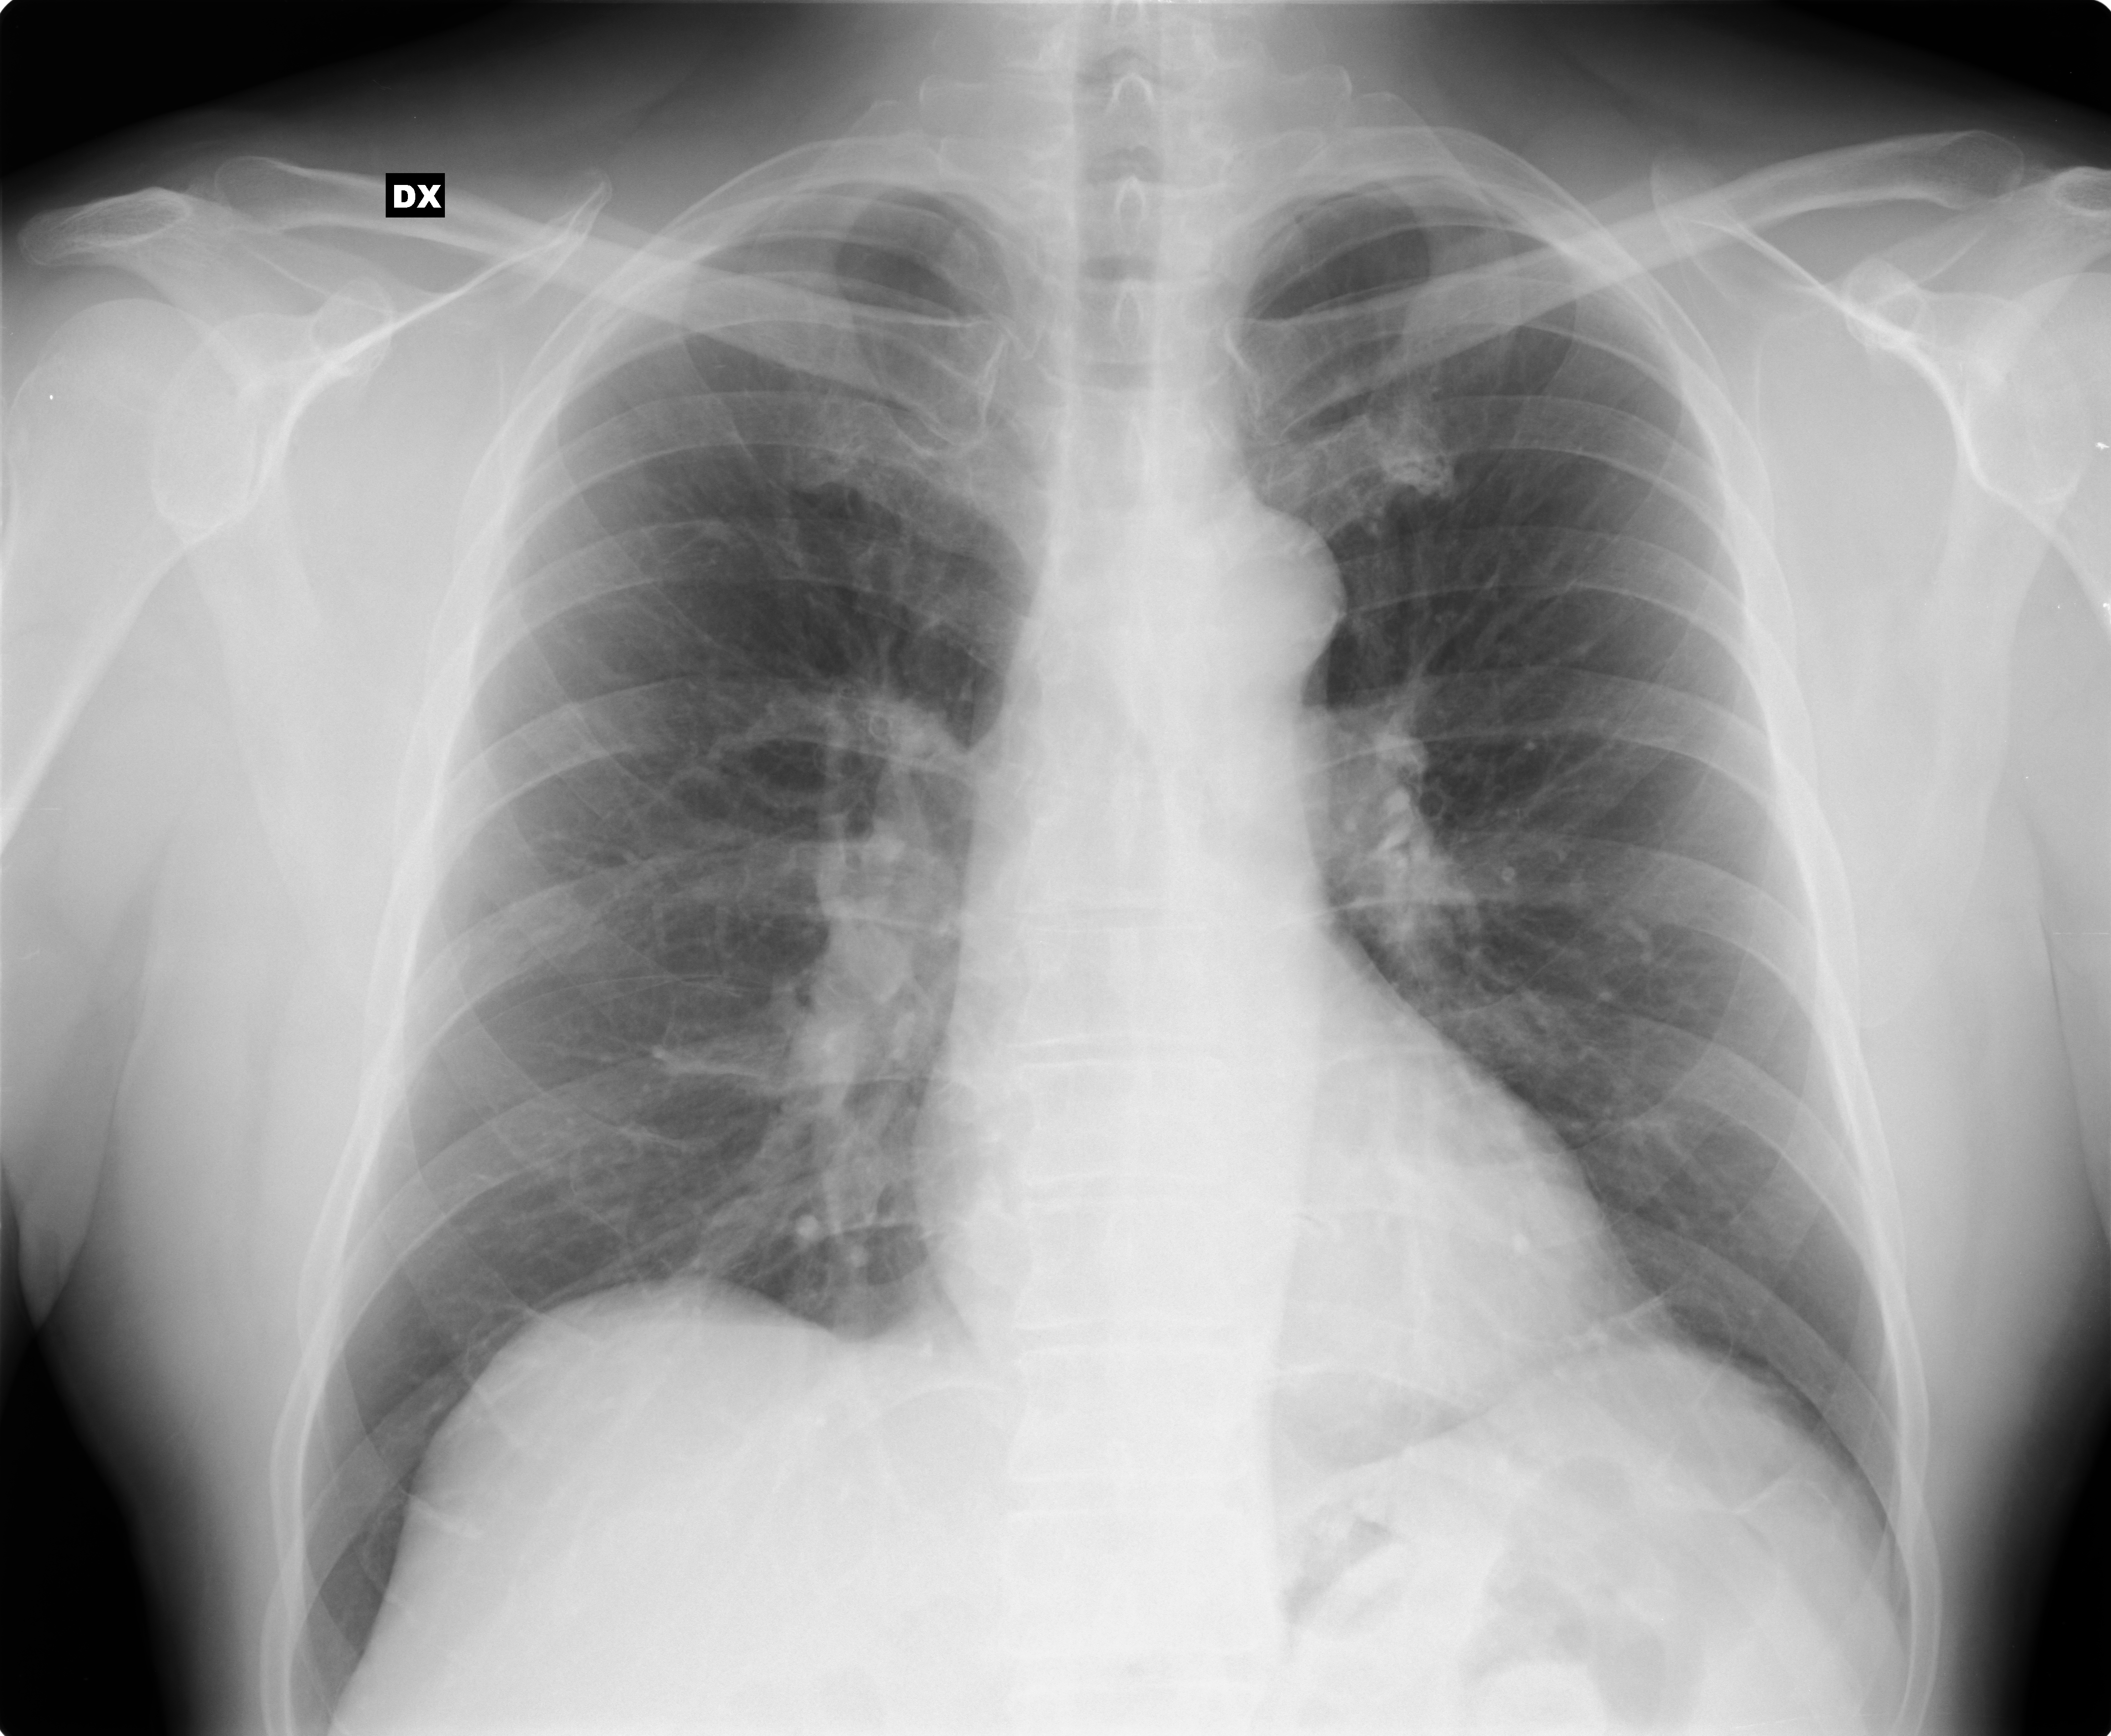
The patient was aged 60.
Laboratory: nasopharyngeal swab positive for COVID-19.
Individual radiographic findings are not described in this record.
Examination: chest radiograph
Sex: male
Radiologist review: no apparent lung pathology